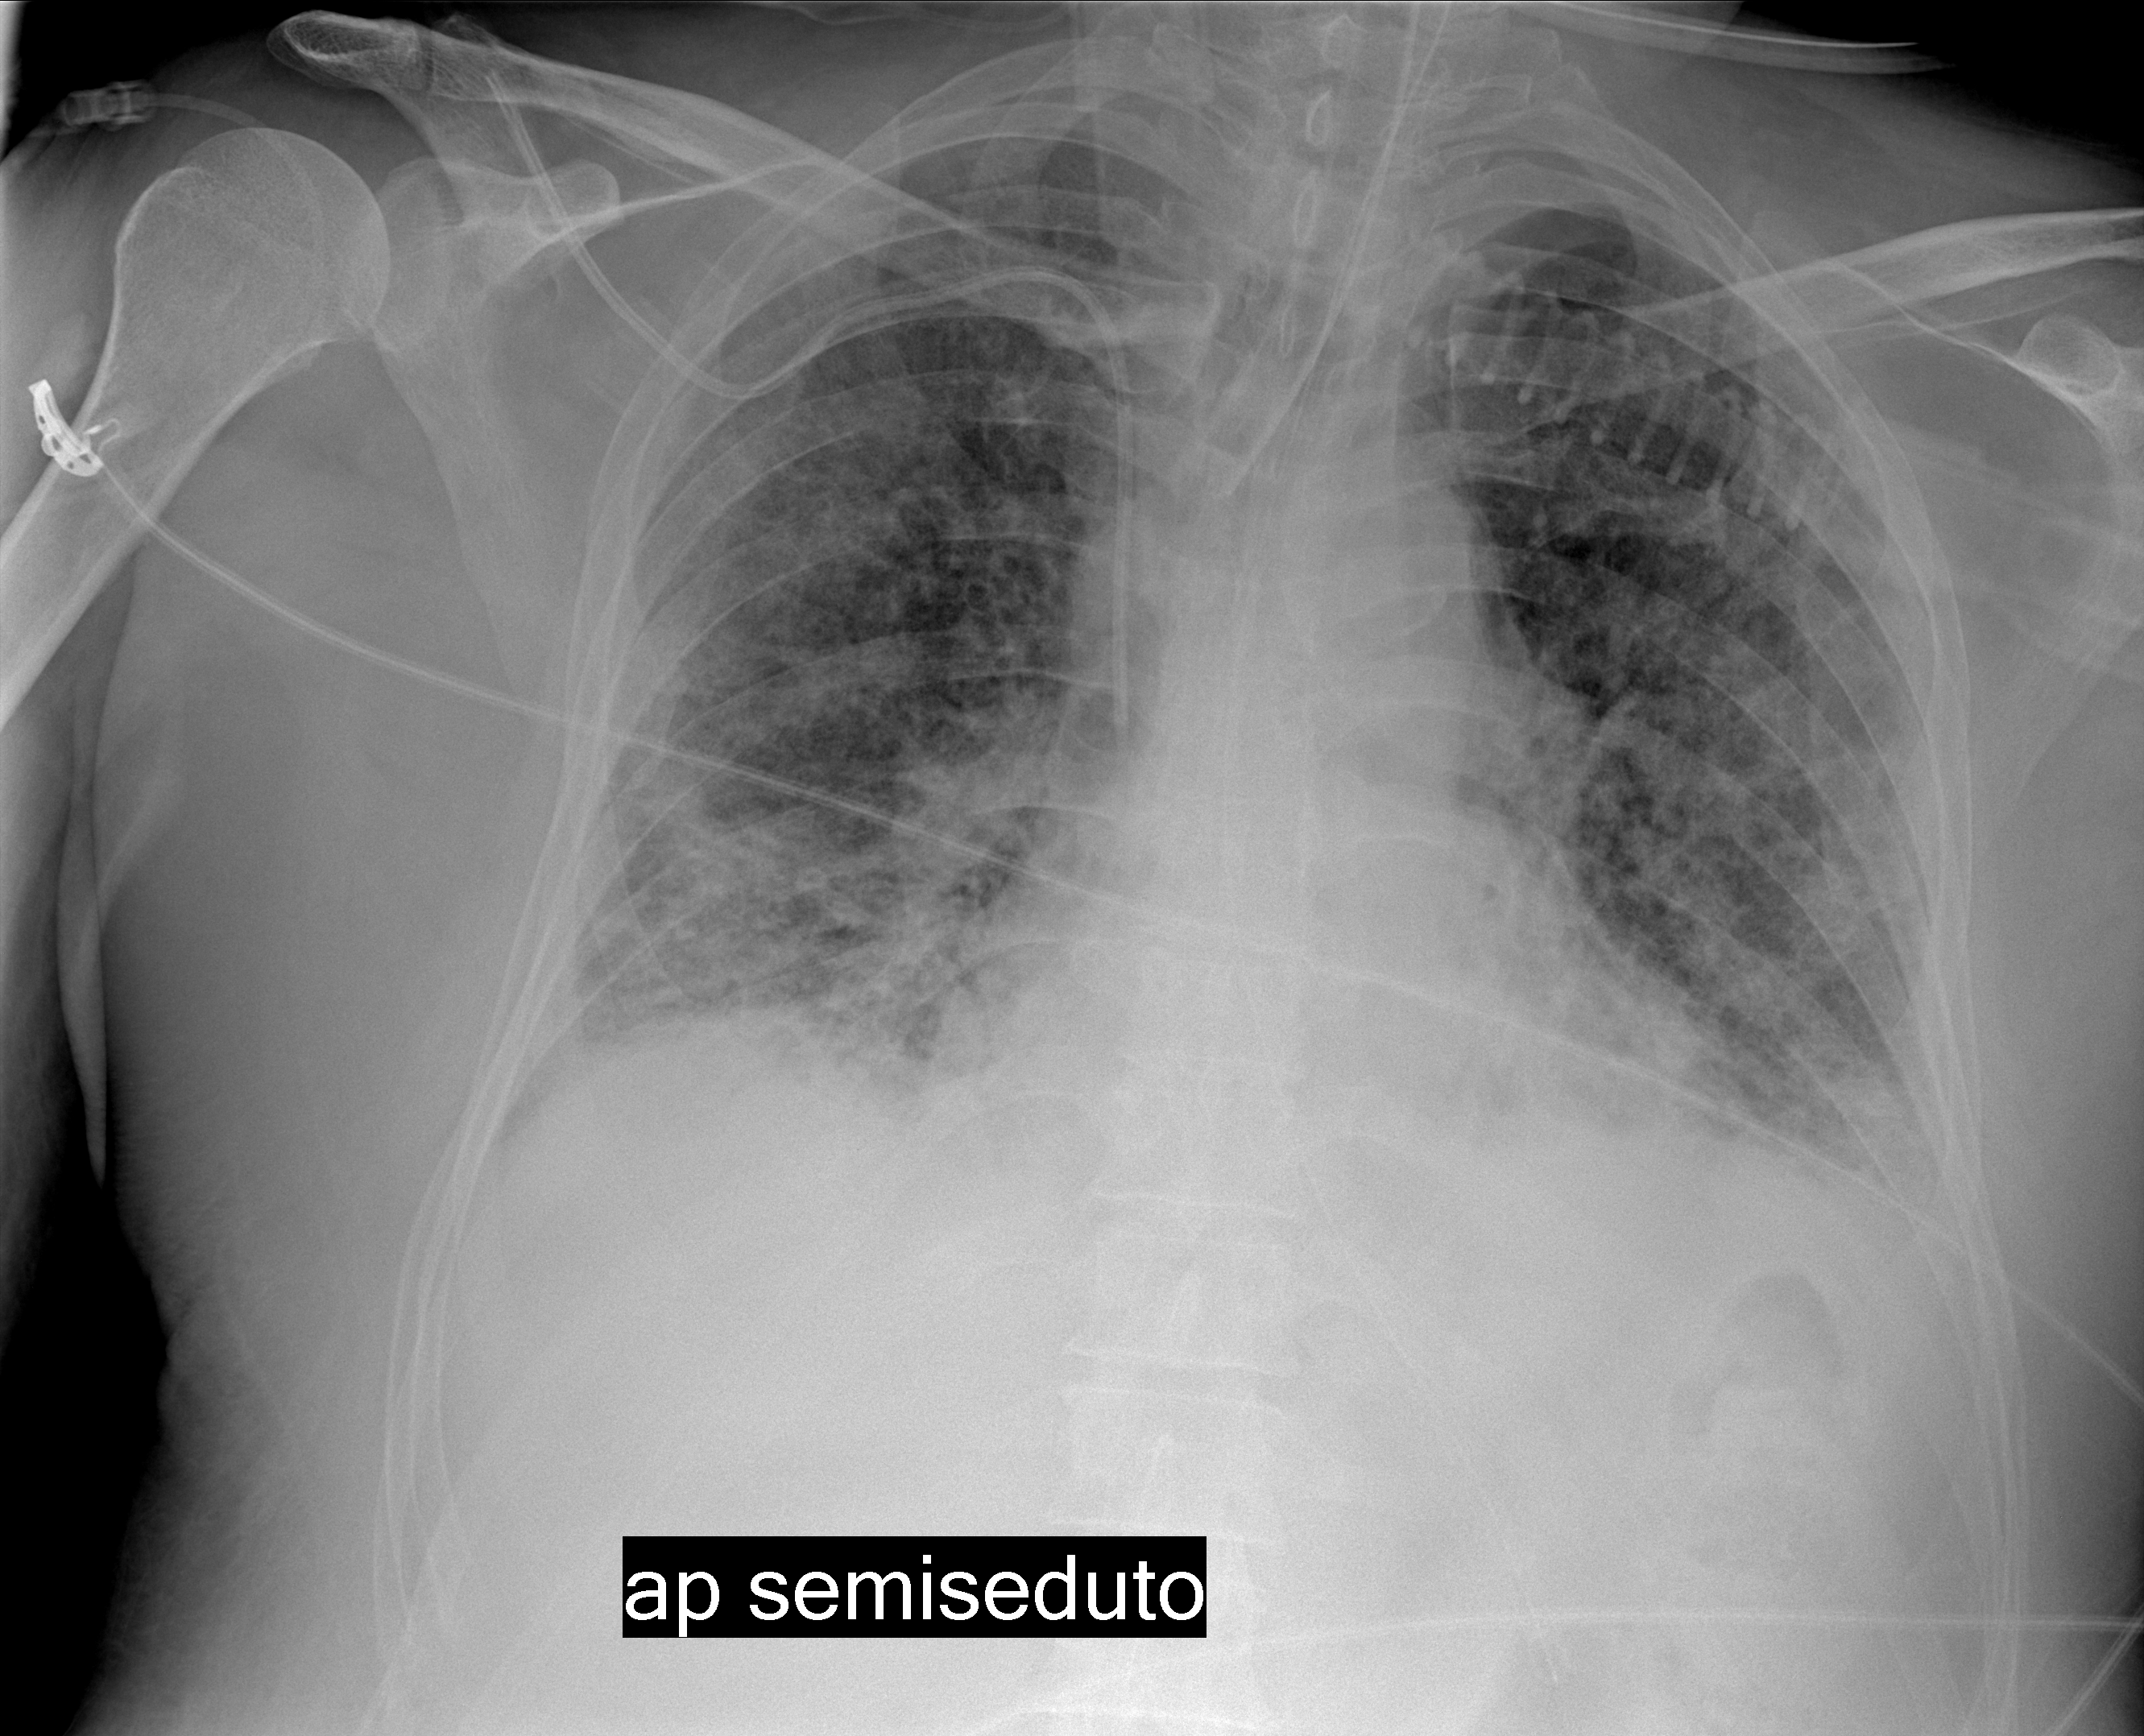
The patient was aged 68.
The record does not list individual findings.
Examination: chest radiograph
Projection: AP (anteroposterior)
Sex: male
COVID-19 swab: positive
Radiologist review: abnormal finding present